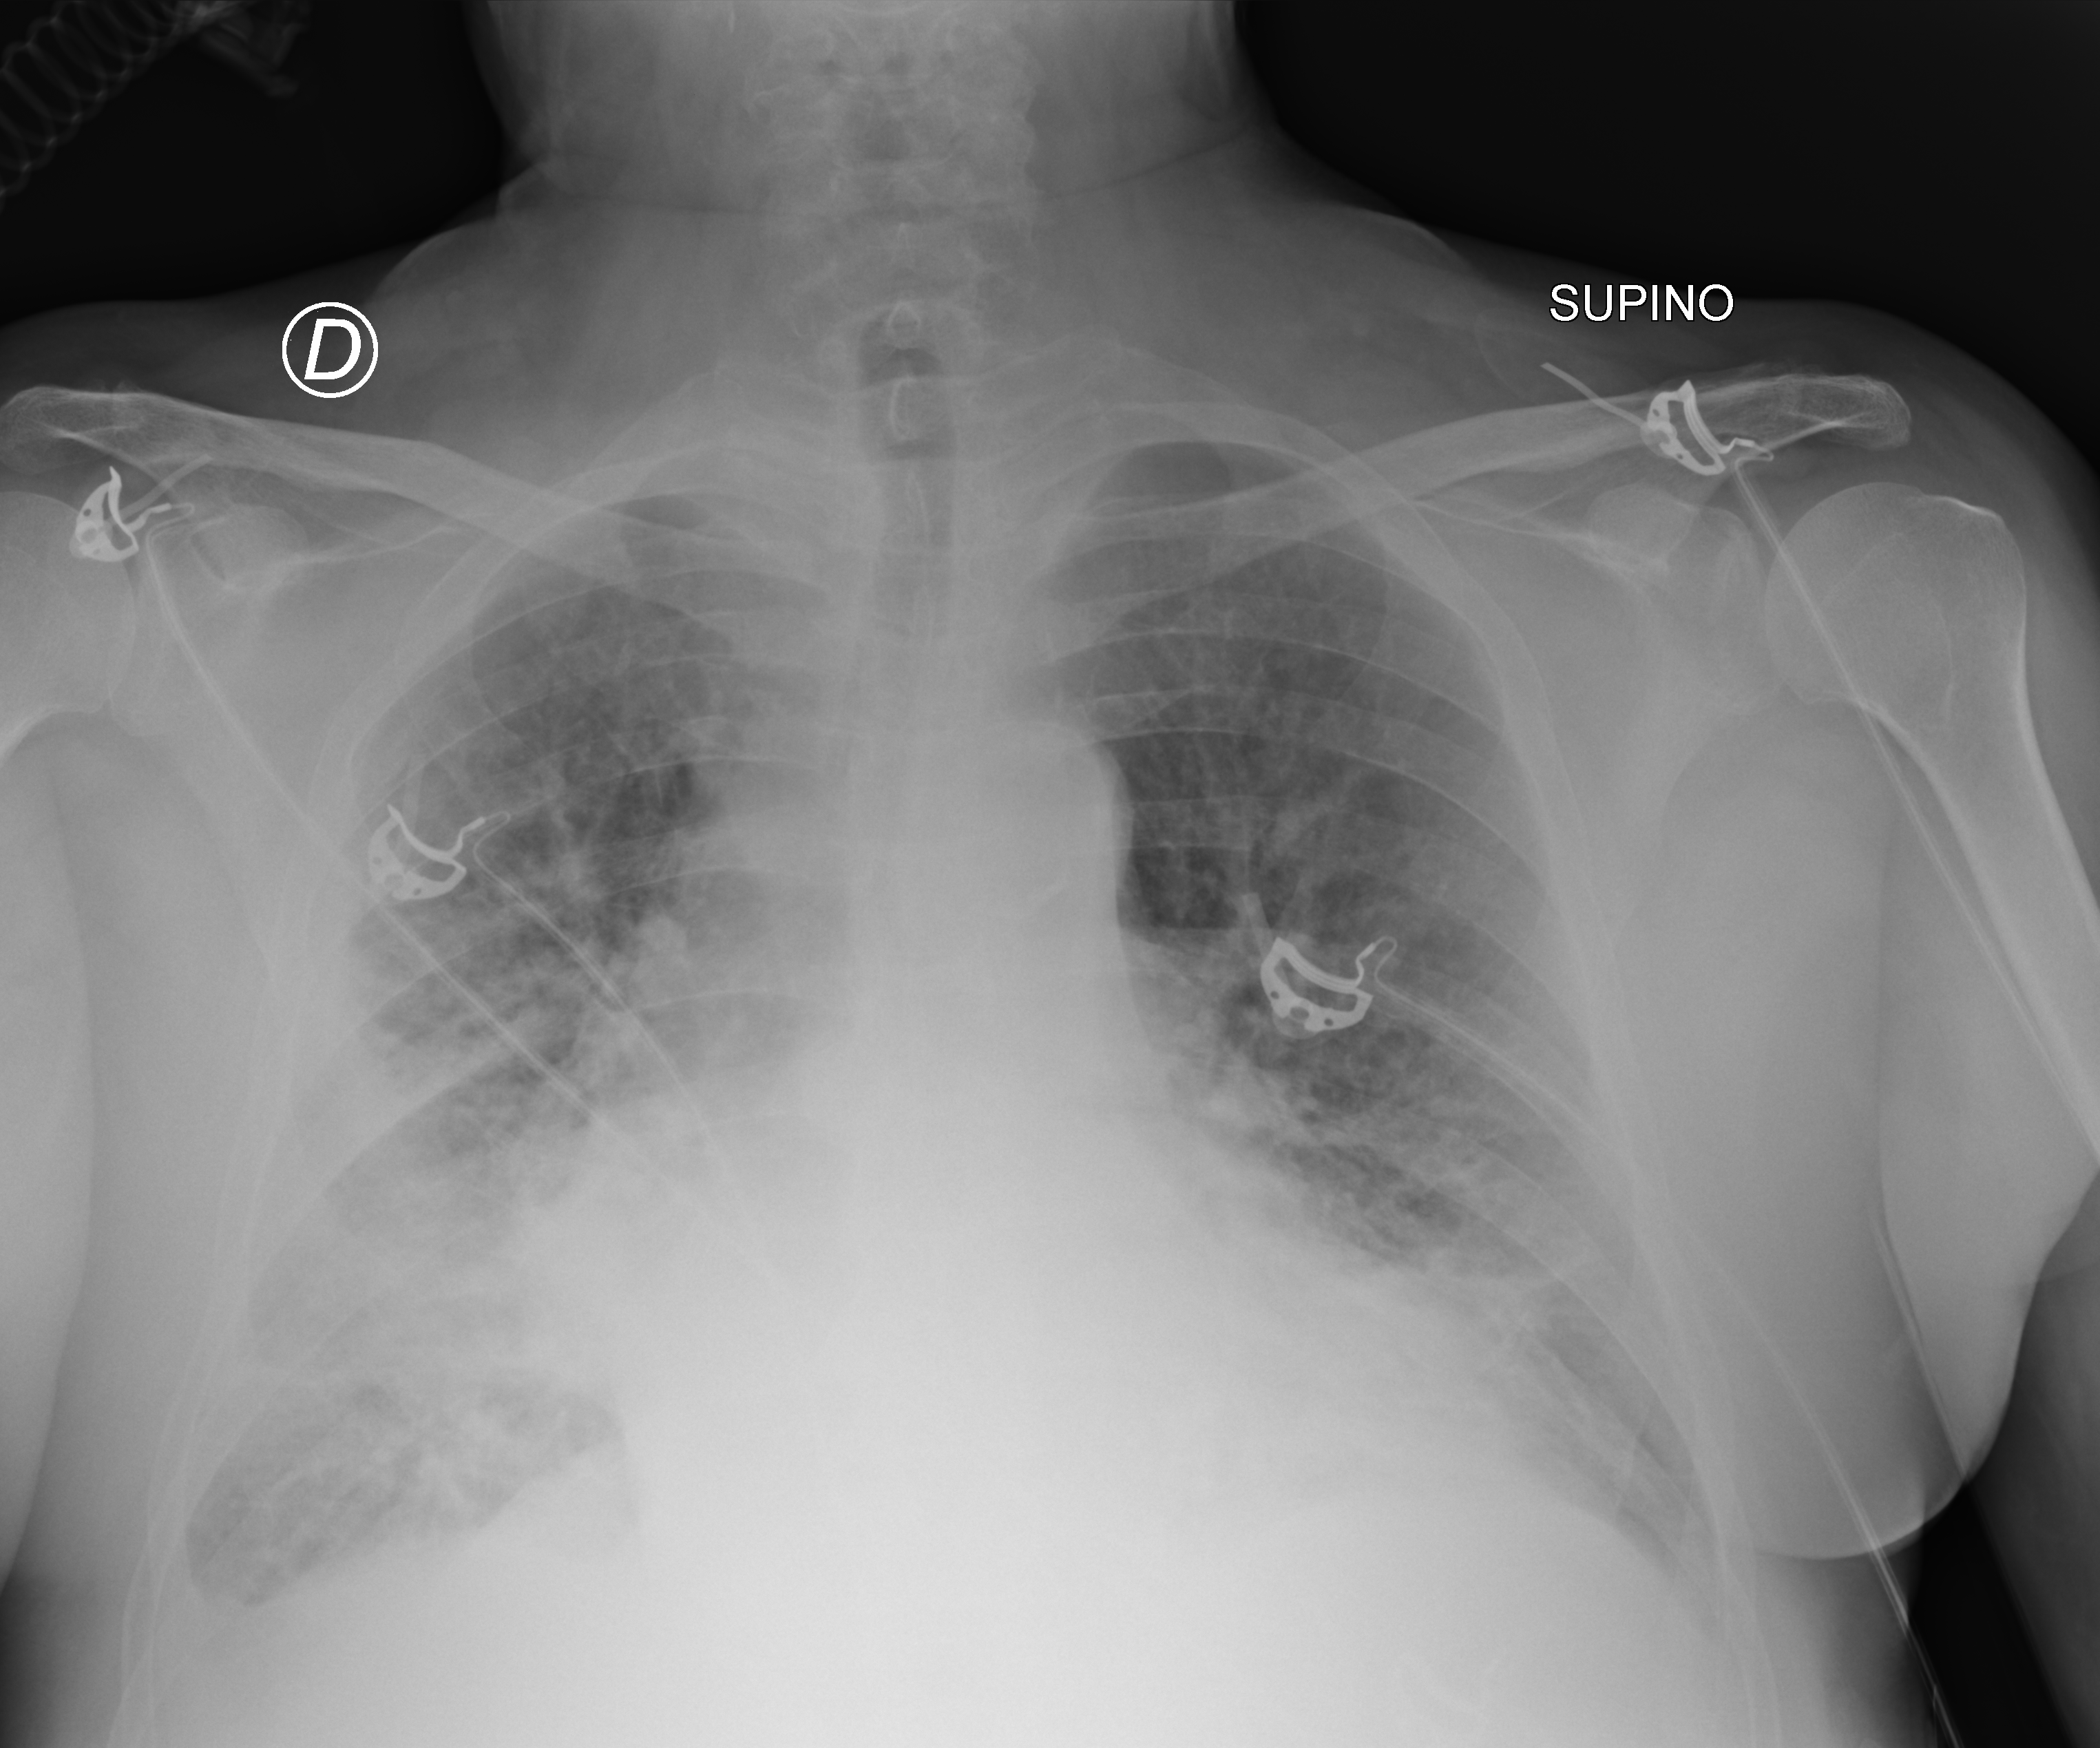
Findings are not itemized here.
Radiograph of the thorax, AP (anteroposterior) projection.
The patient tested negative for COVID-19 on a nasopharyngeal swab.
A radiological abnormality was recorded.